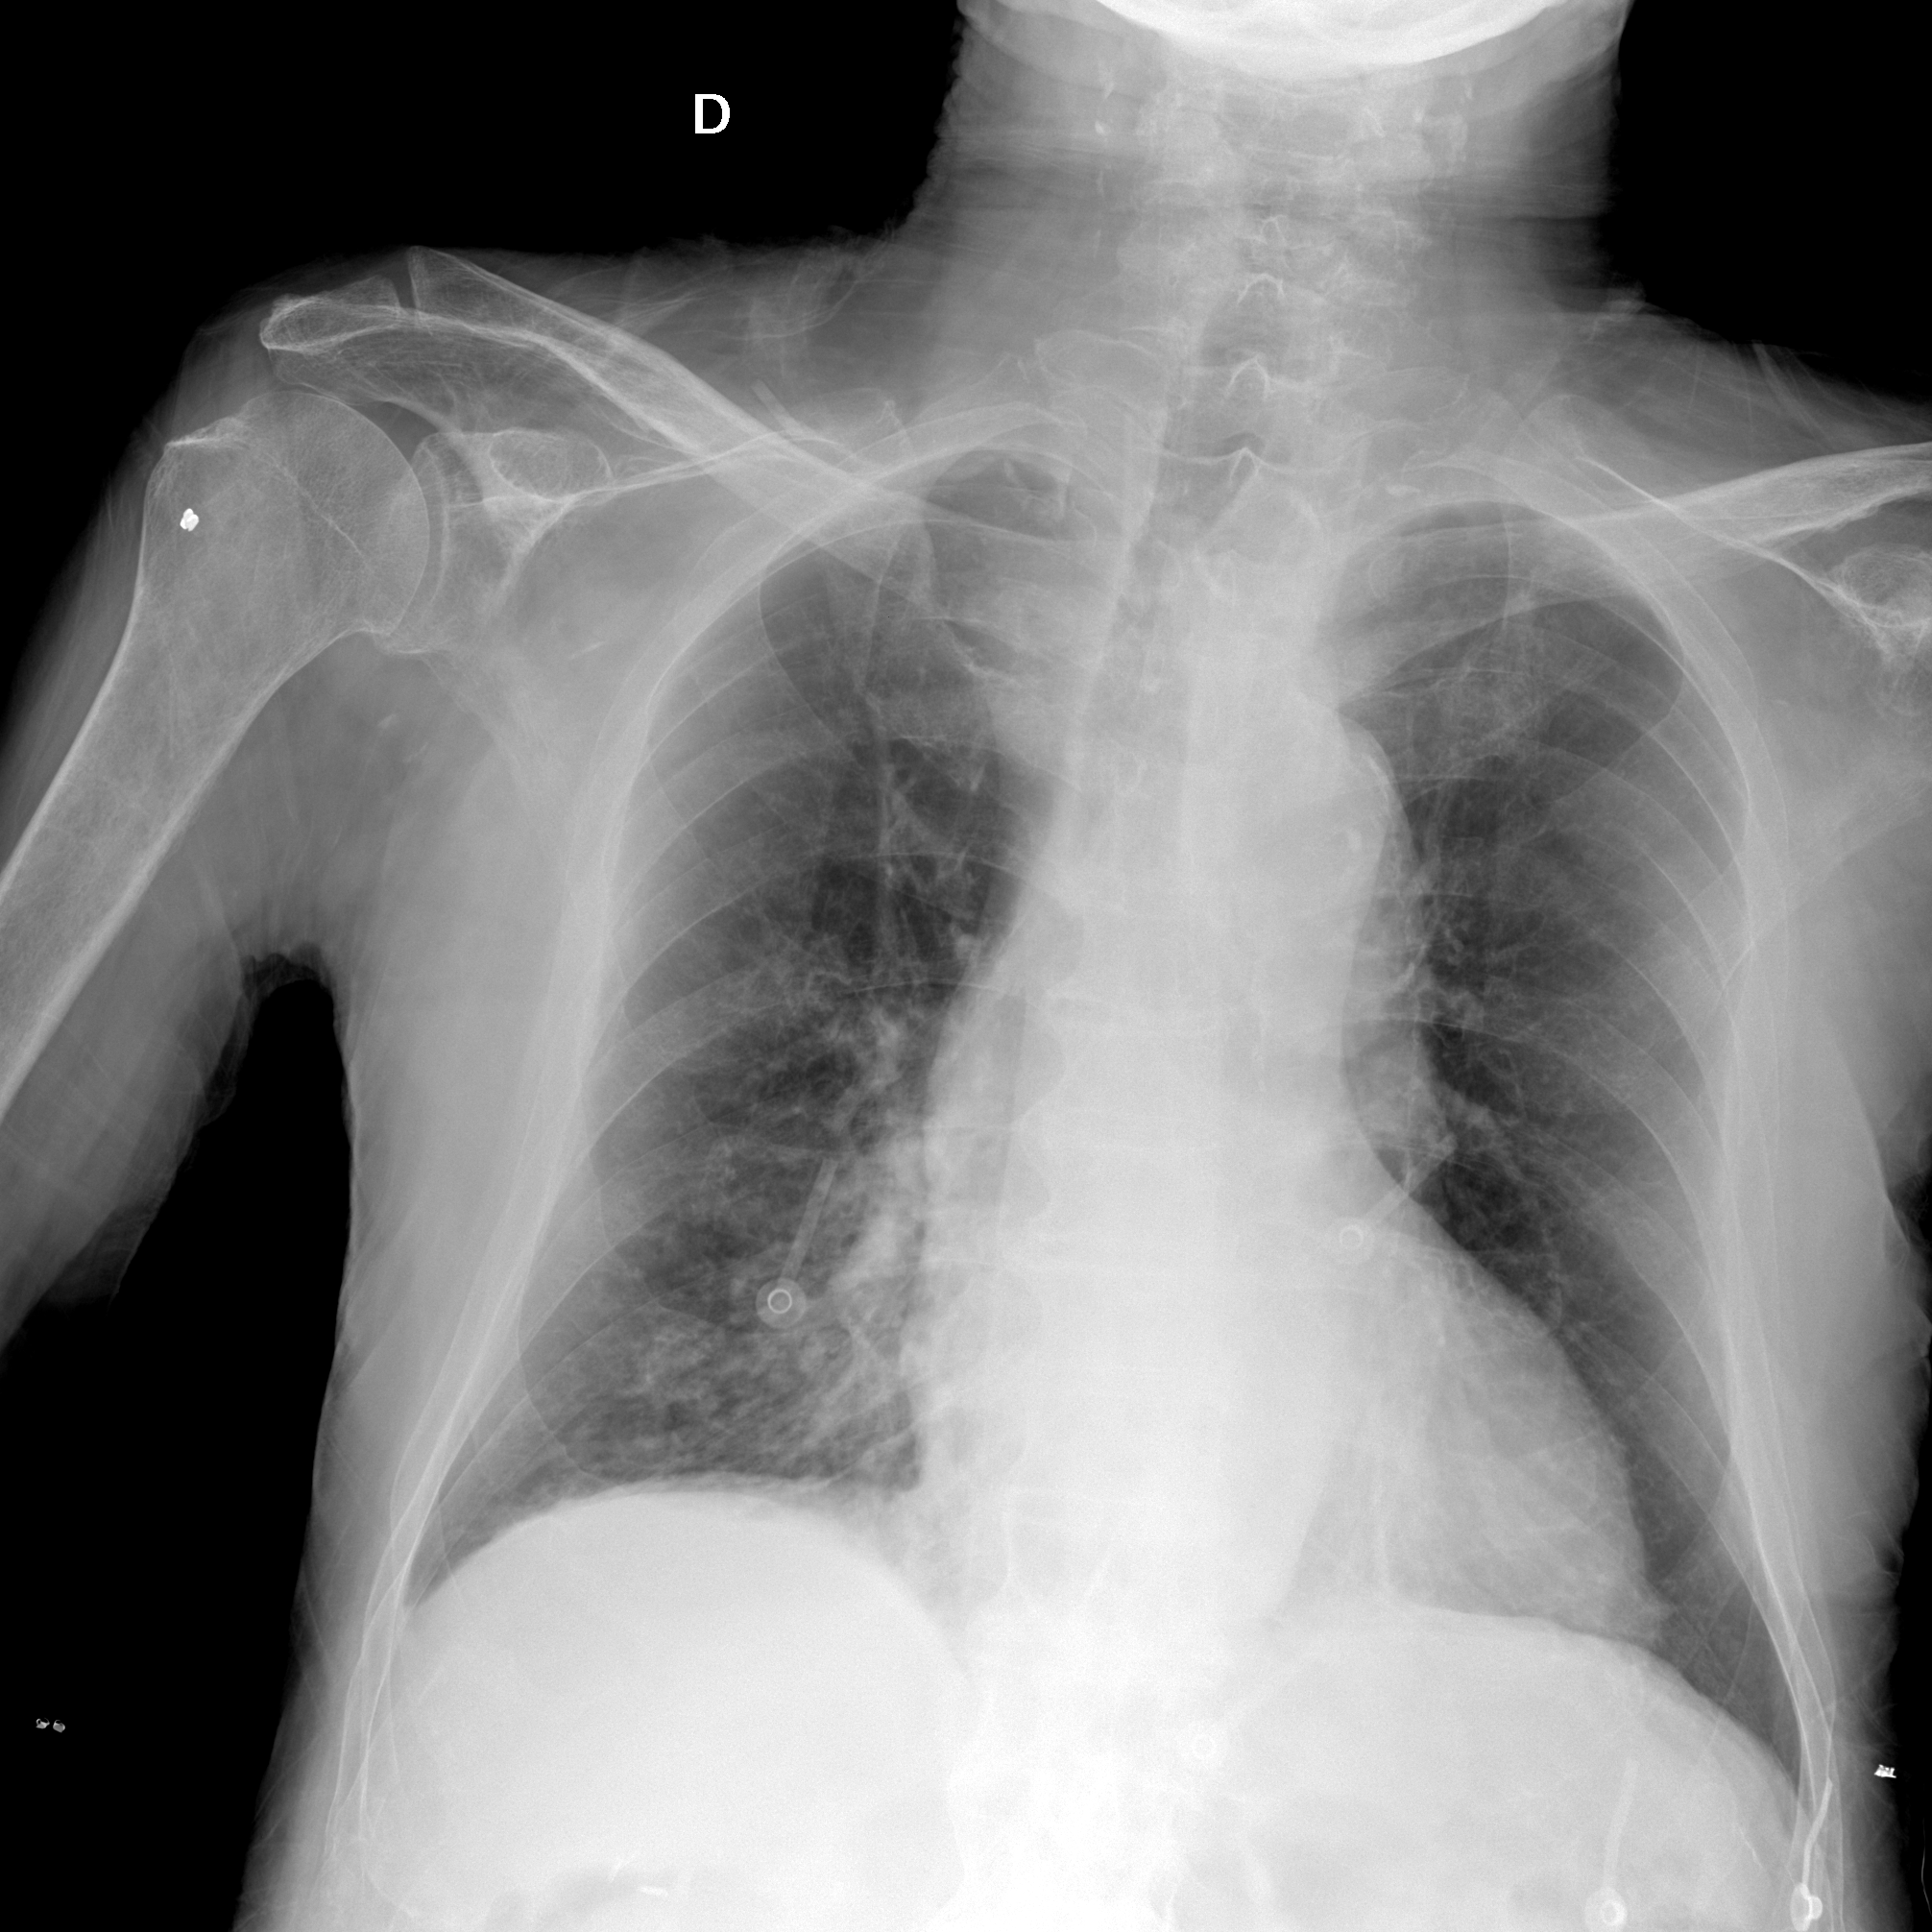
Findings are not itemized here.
{
  "study": "CXR",
  "view": "anteroposterior (AP)",
  "sars_cov_2_swab": "negative (virus not detected)",
  "finding_label": "abnormal (finding recorded)"
}